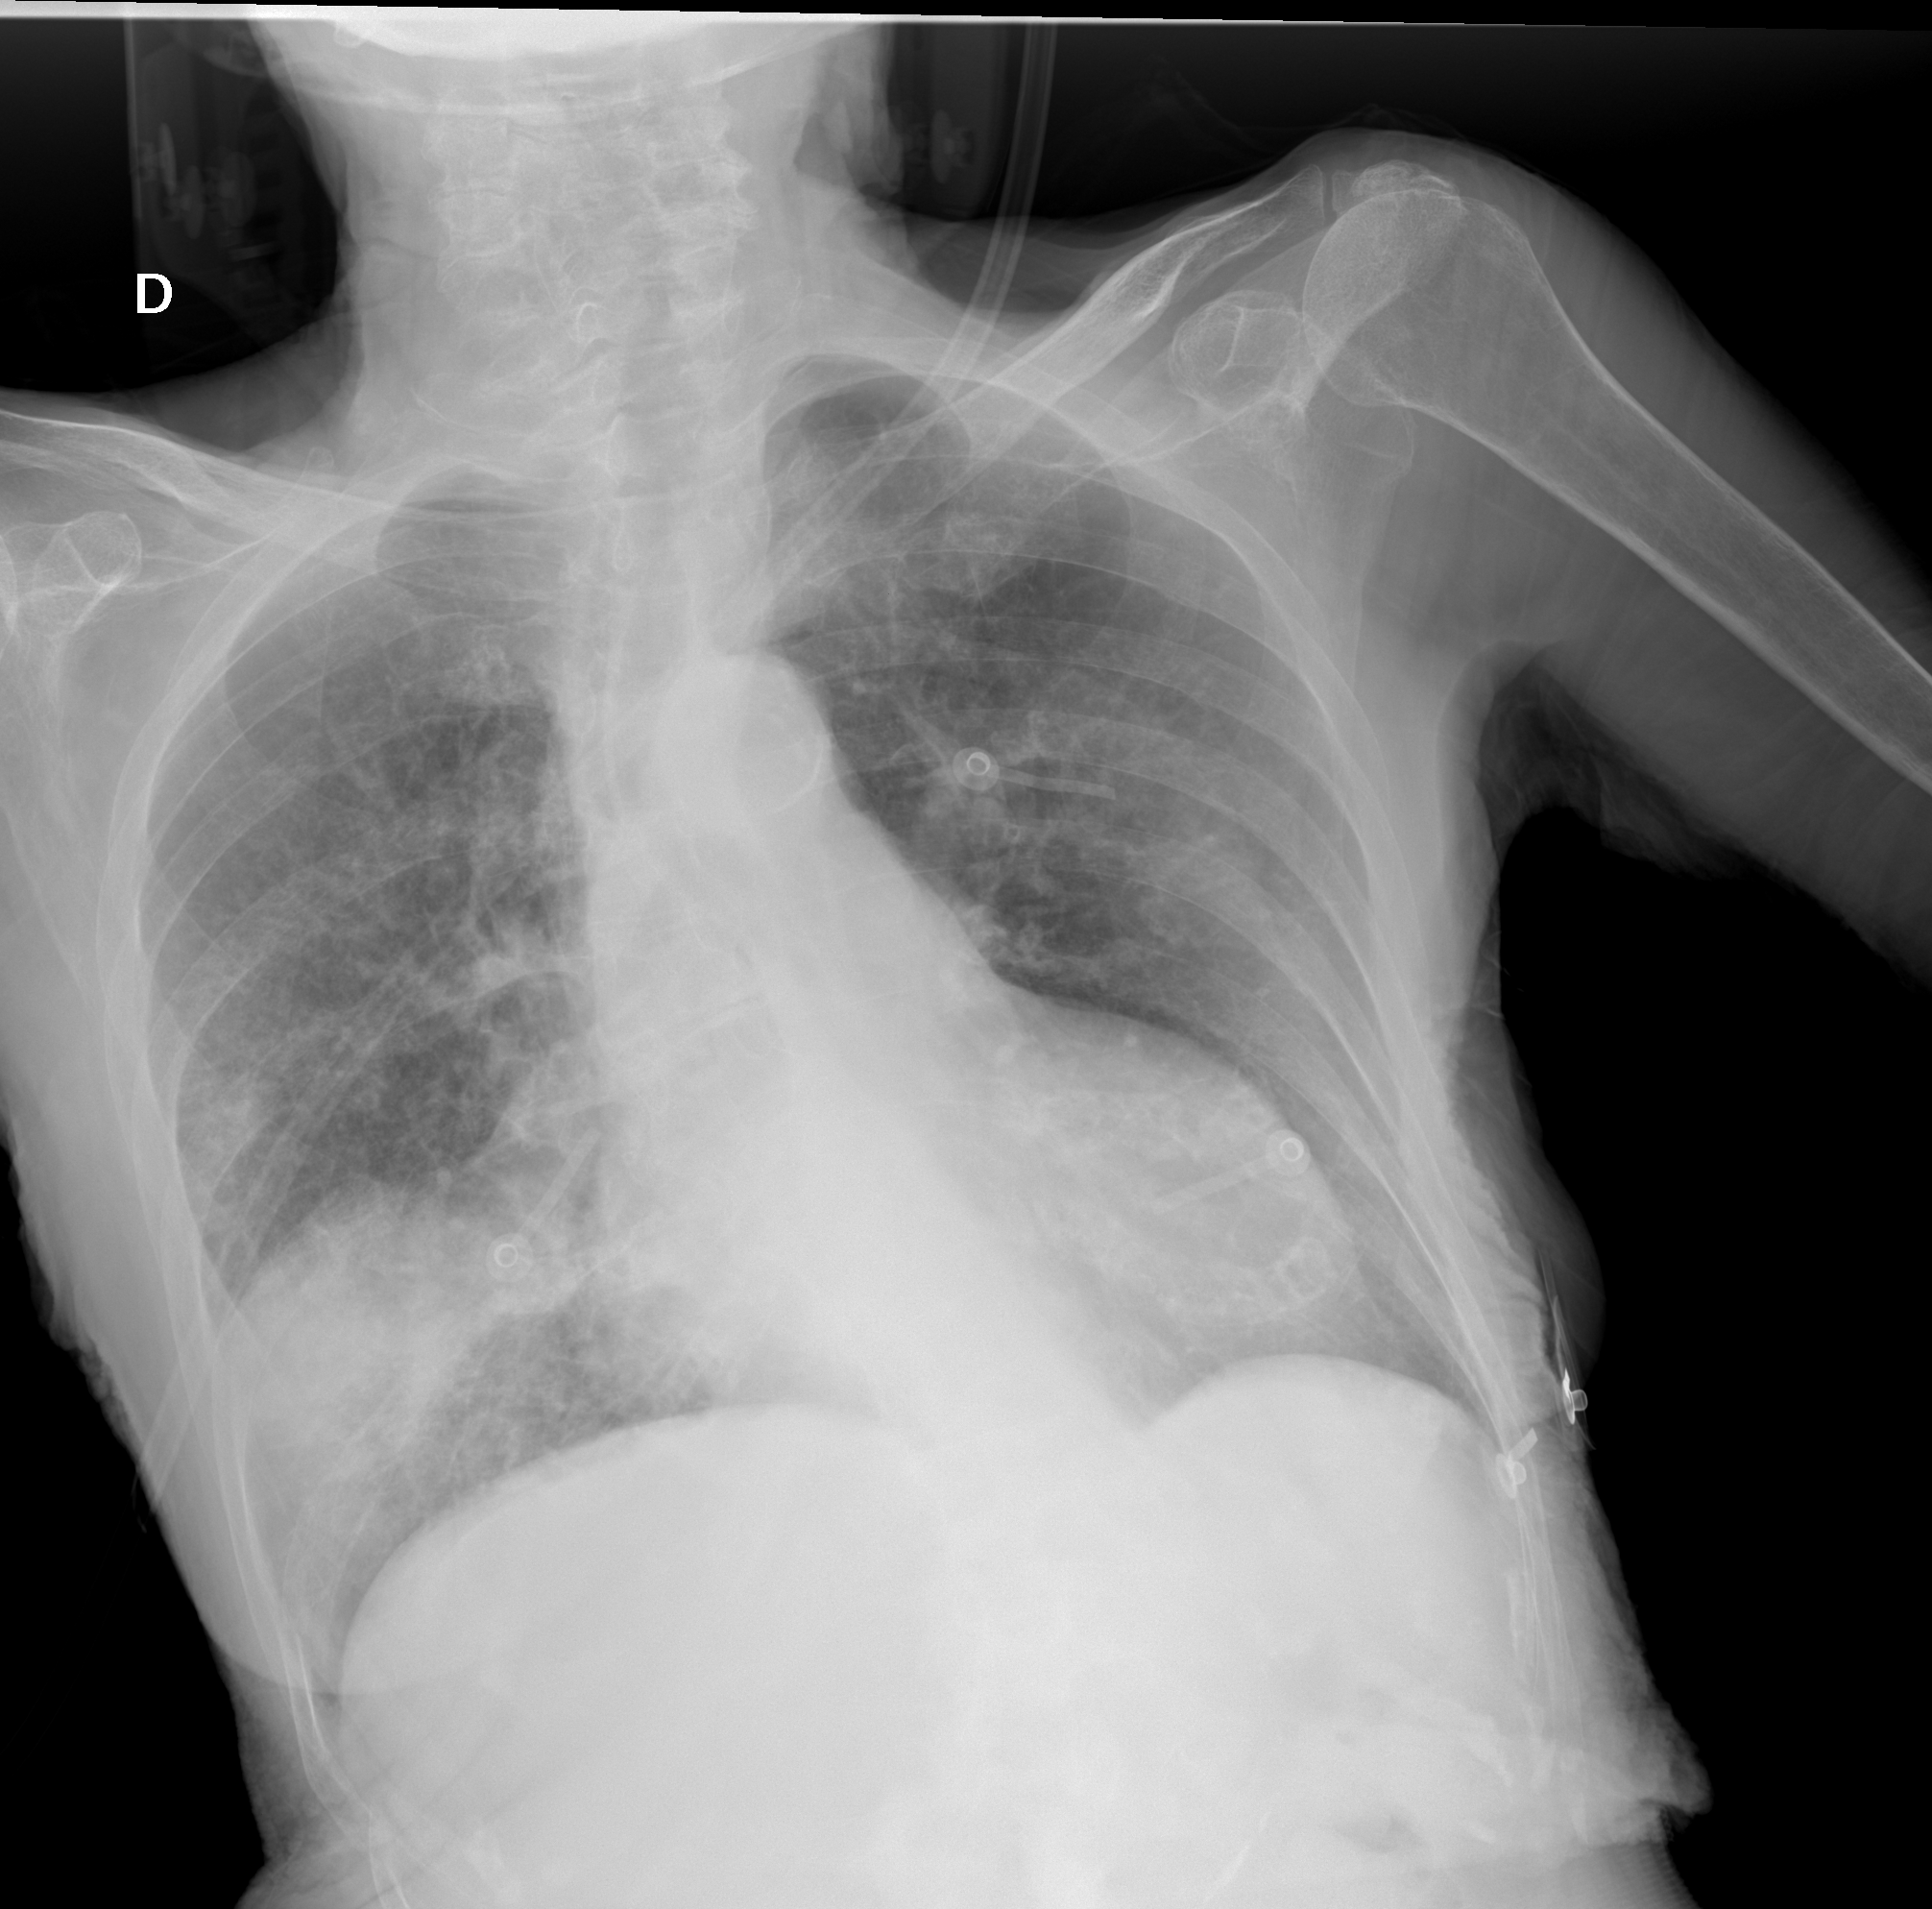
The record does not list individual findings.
Chest radiograph, AP (anteroposterior) view.
The patient tested negative for COVID-19 on a nasopharyngeal swab.
An abnormal finding was recorded.